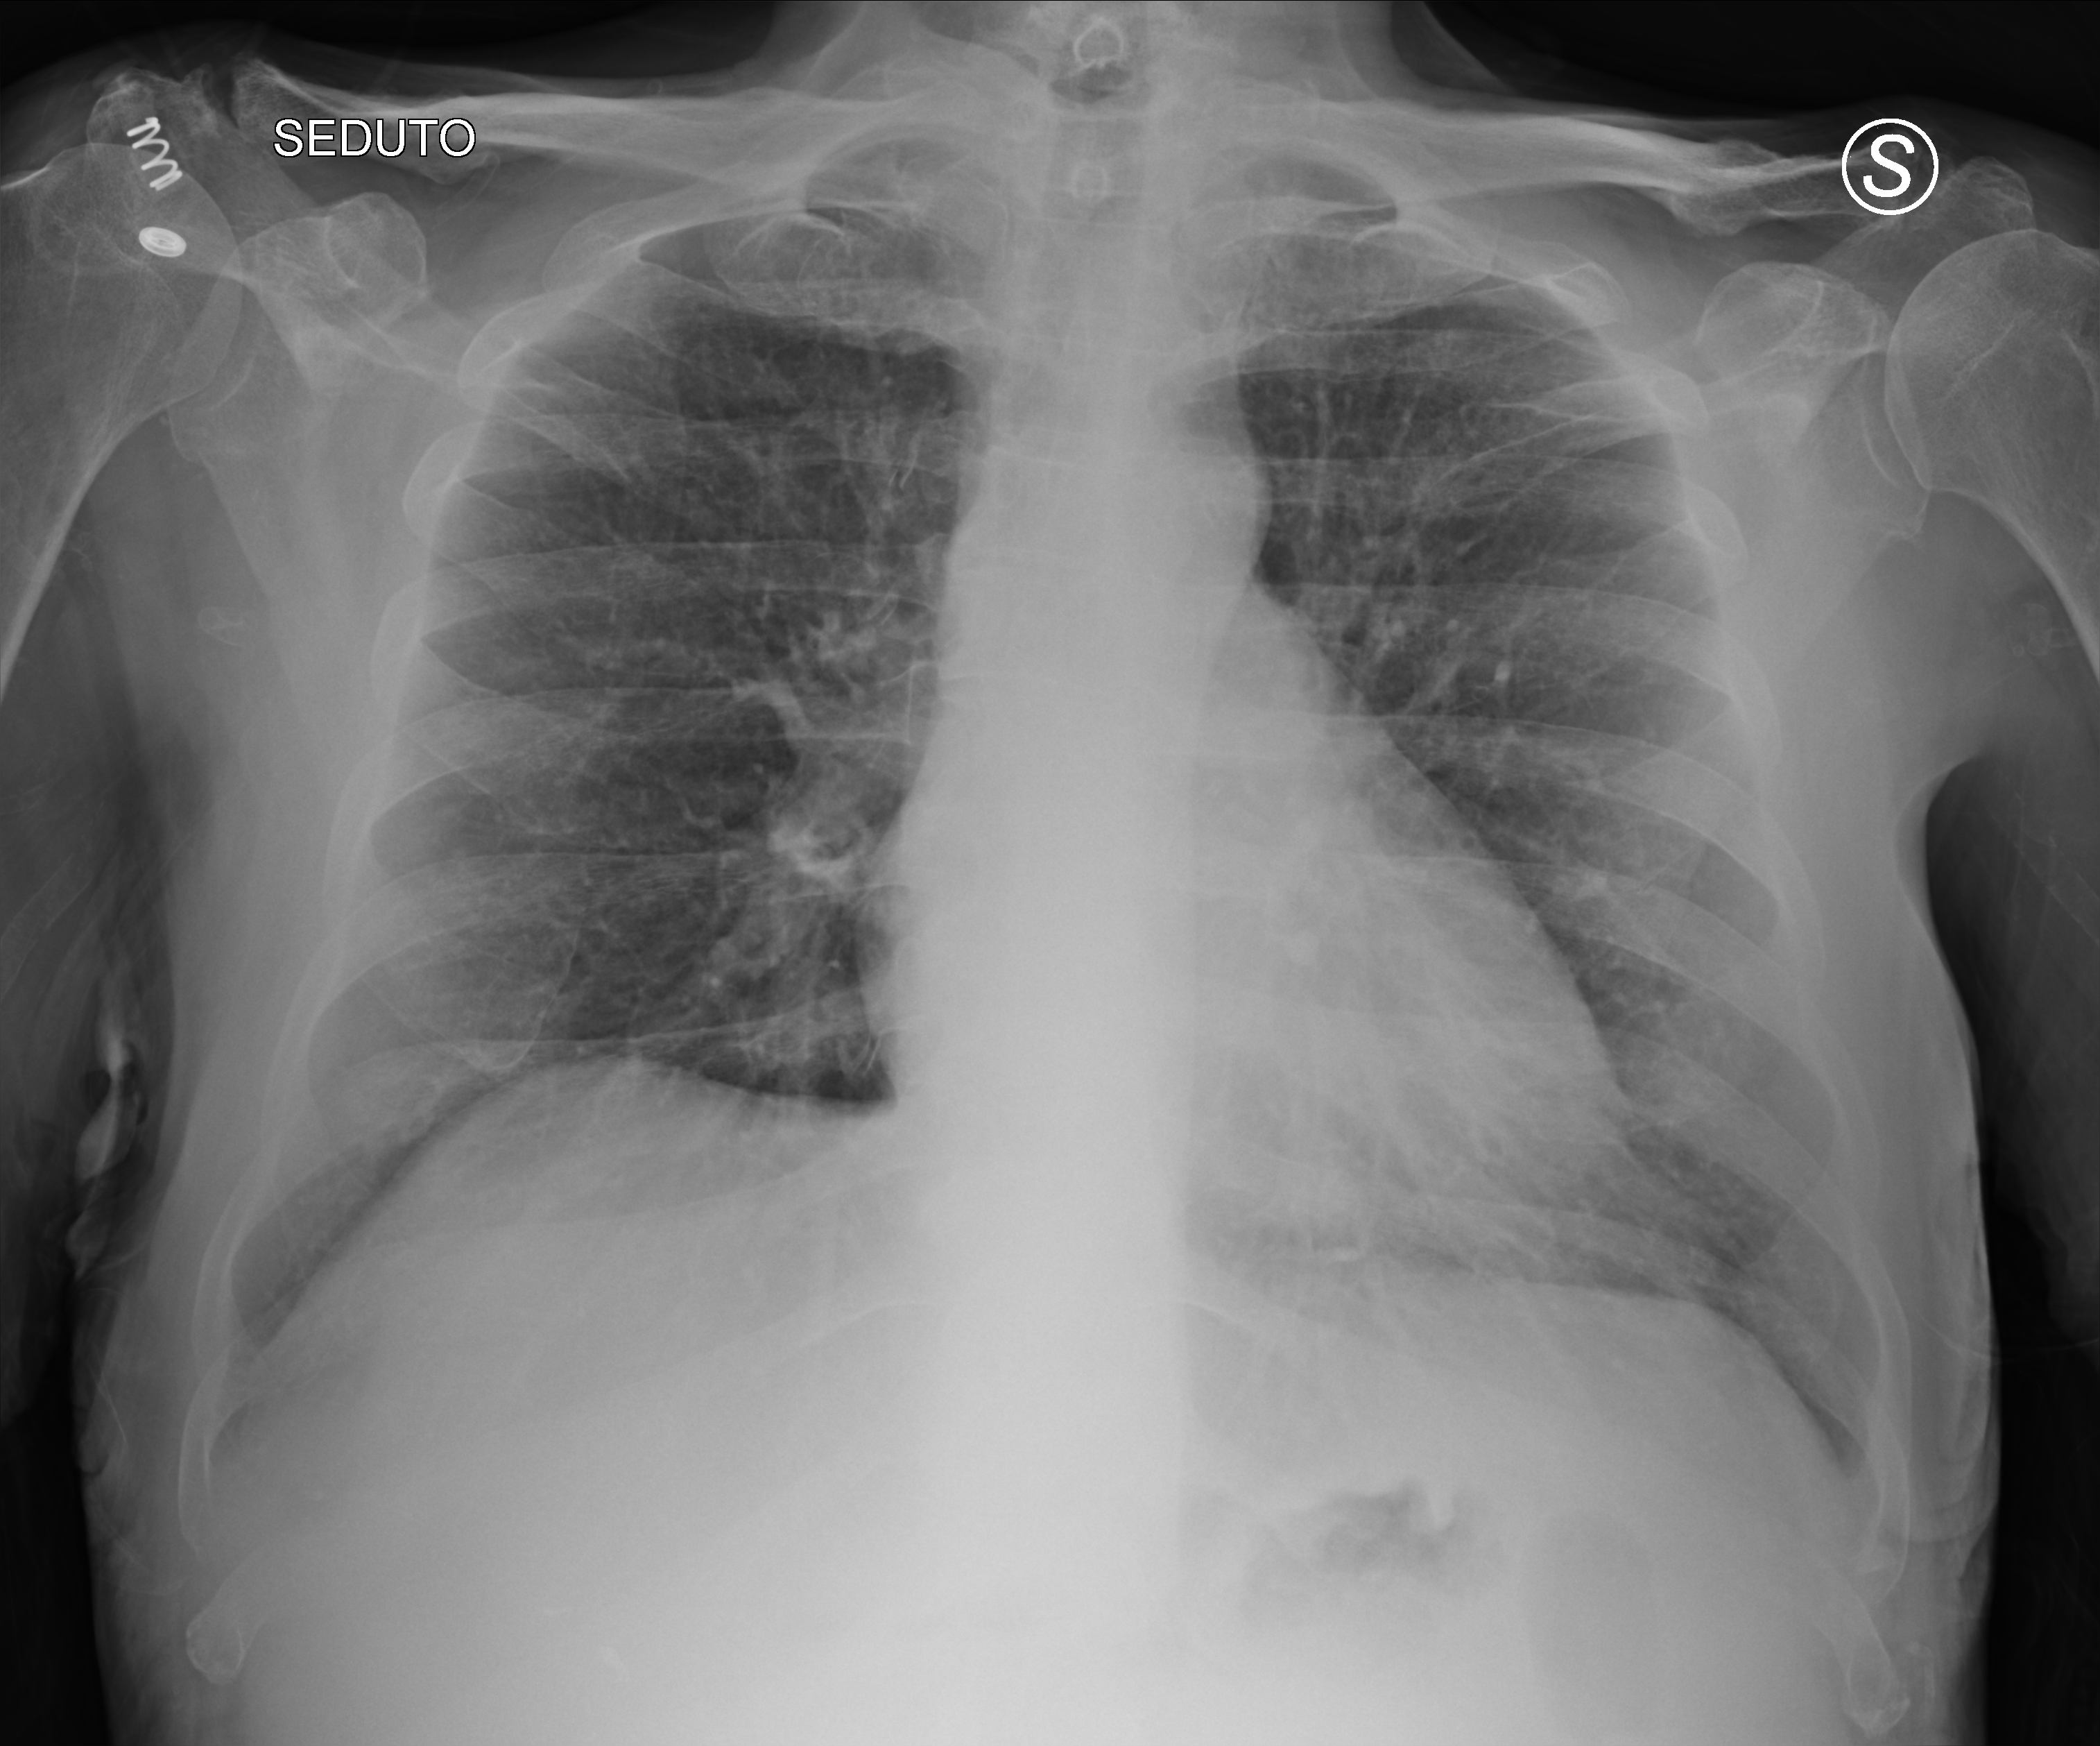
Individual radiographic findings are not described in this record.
Chest radiograph, anteroposterior (AP) view.
A nasopharyngeal swab did not detect SARS-CoV-2 in this patient.
The examination was labelled as showing no apparent lung abnormality.